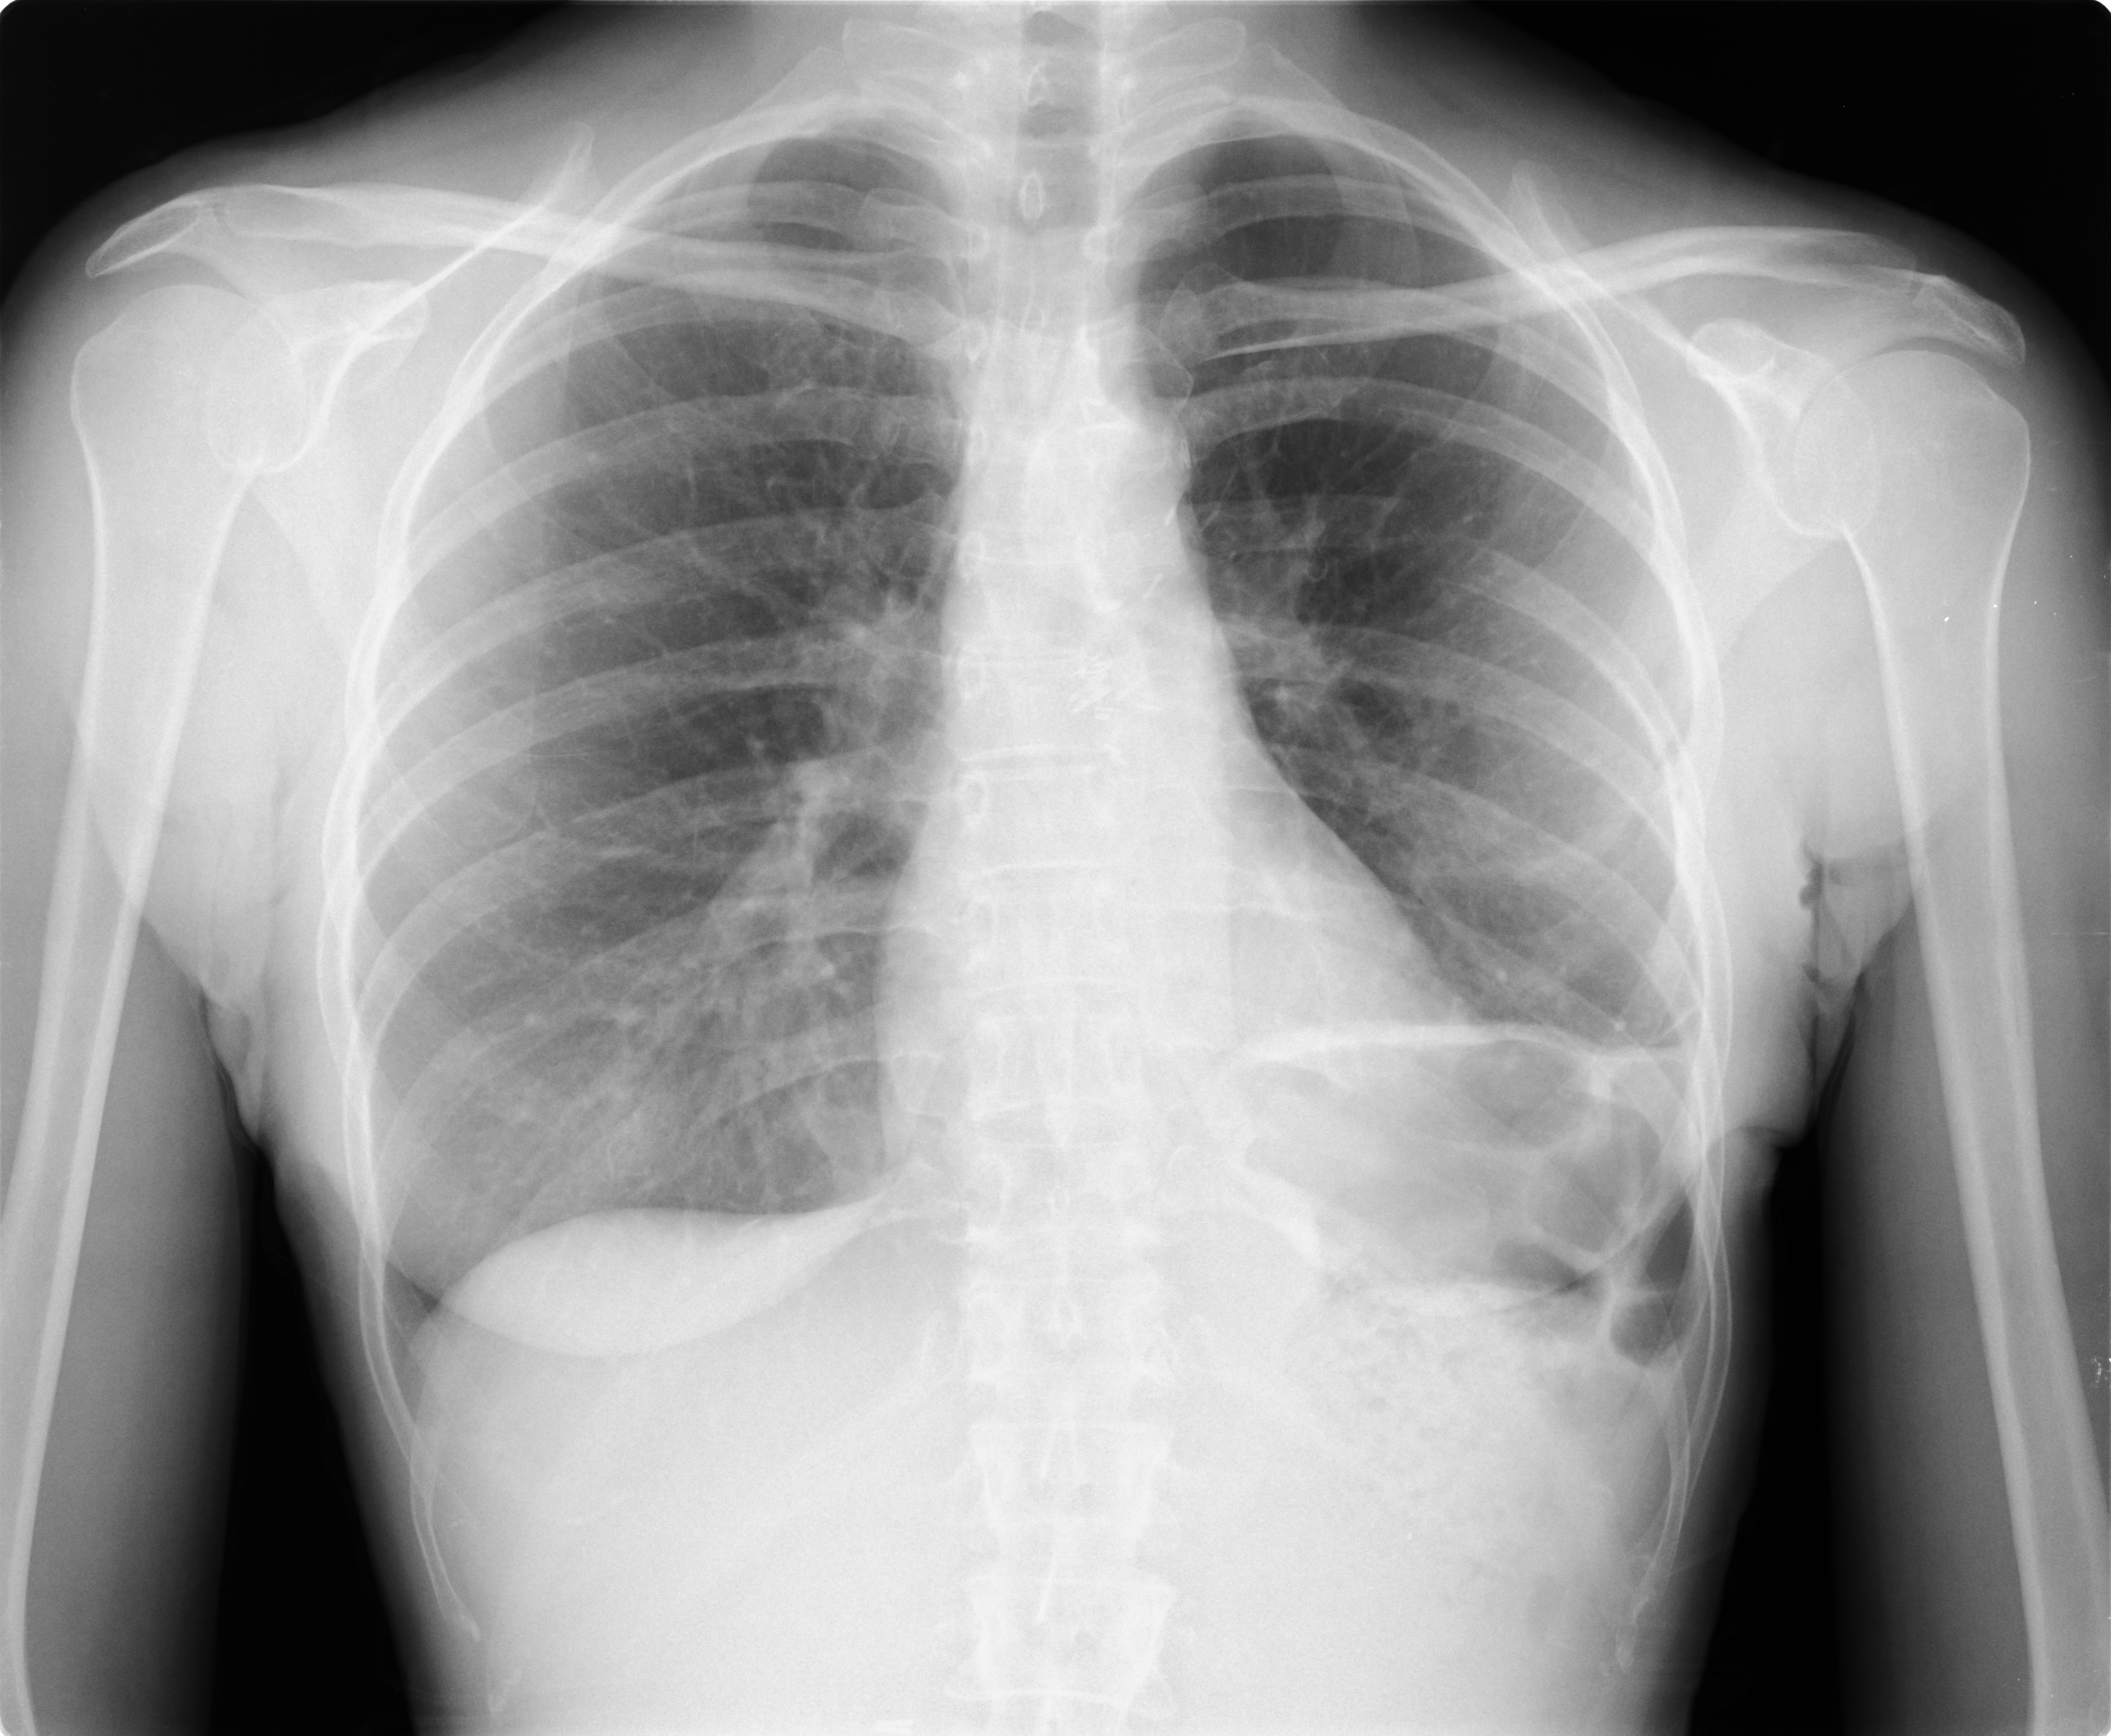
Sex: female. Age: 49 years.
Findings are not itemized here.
Chest X-ray (CXR).
The patient's COVID-19 swab test came back positive.
The radiologists saw no apparent lung abnormality.